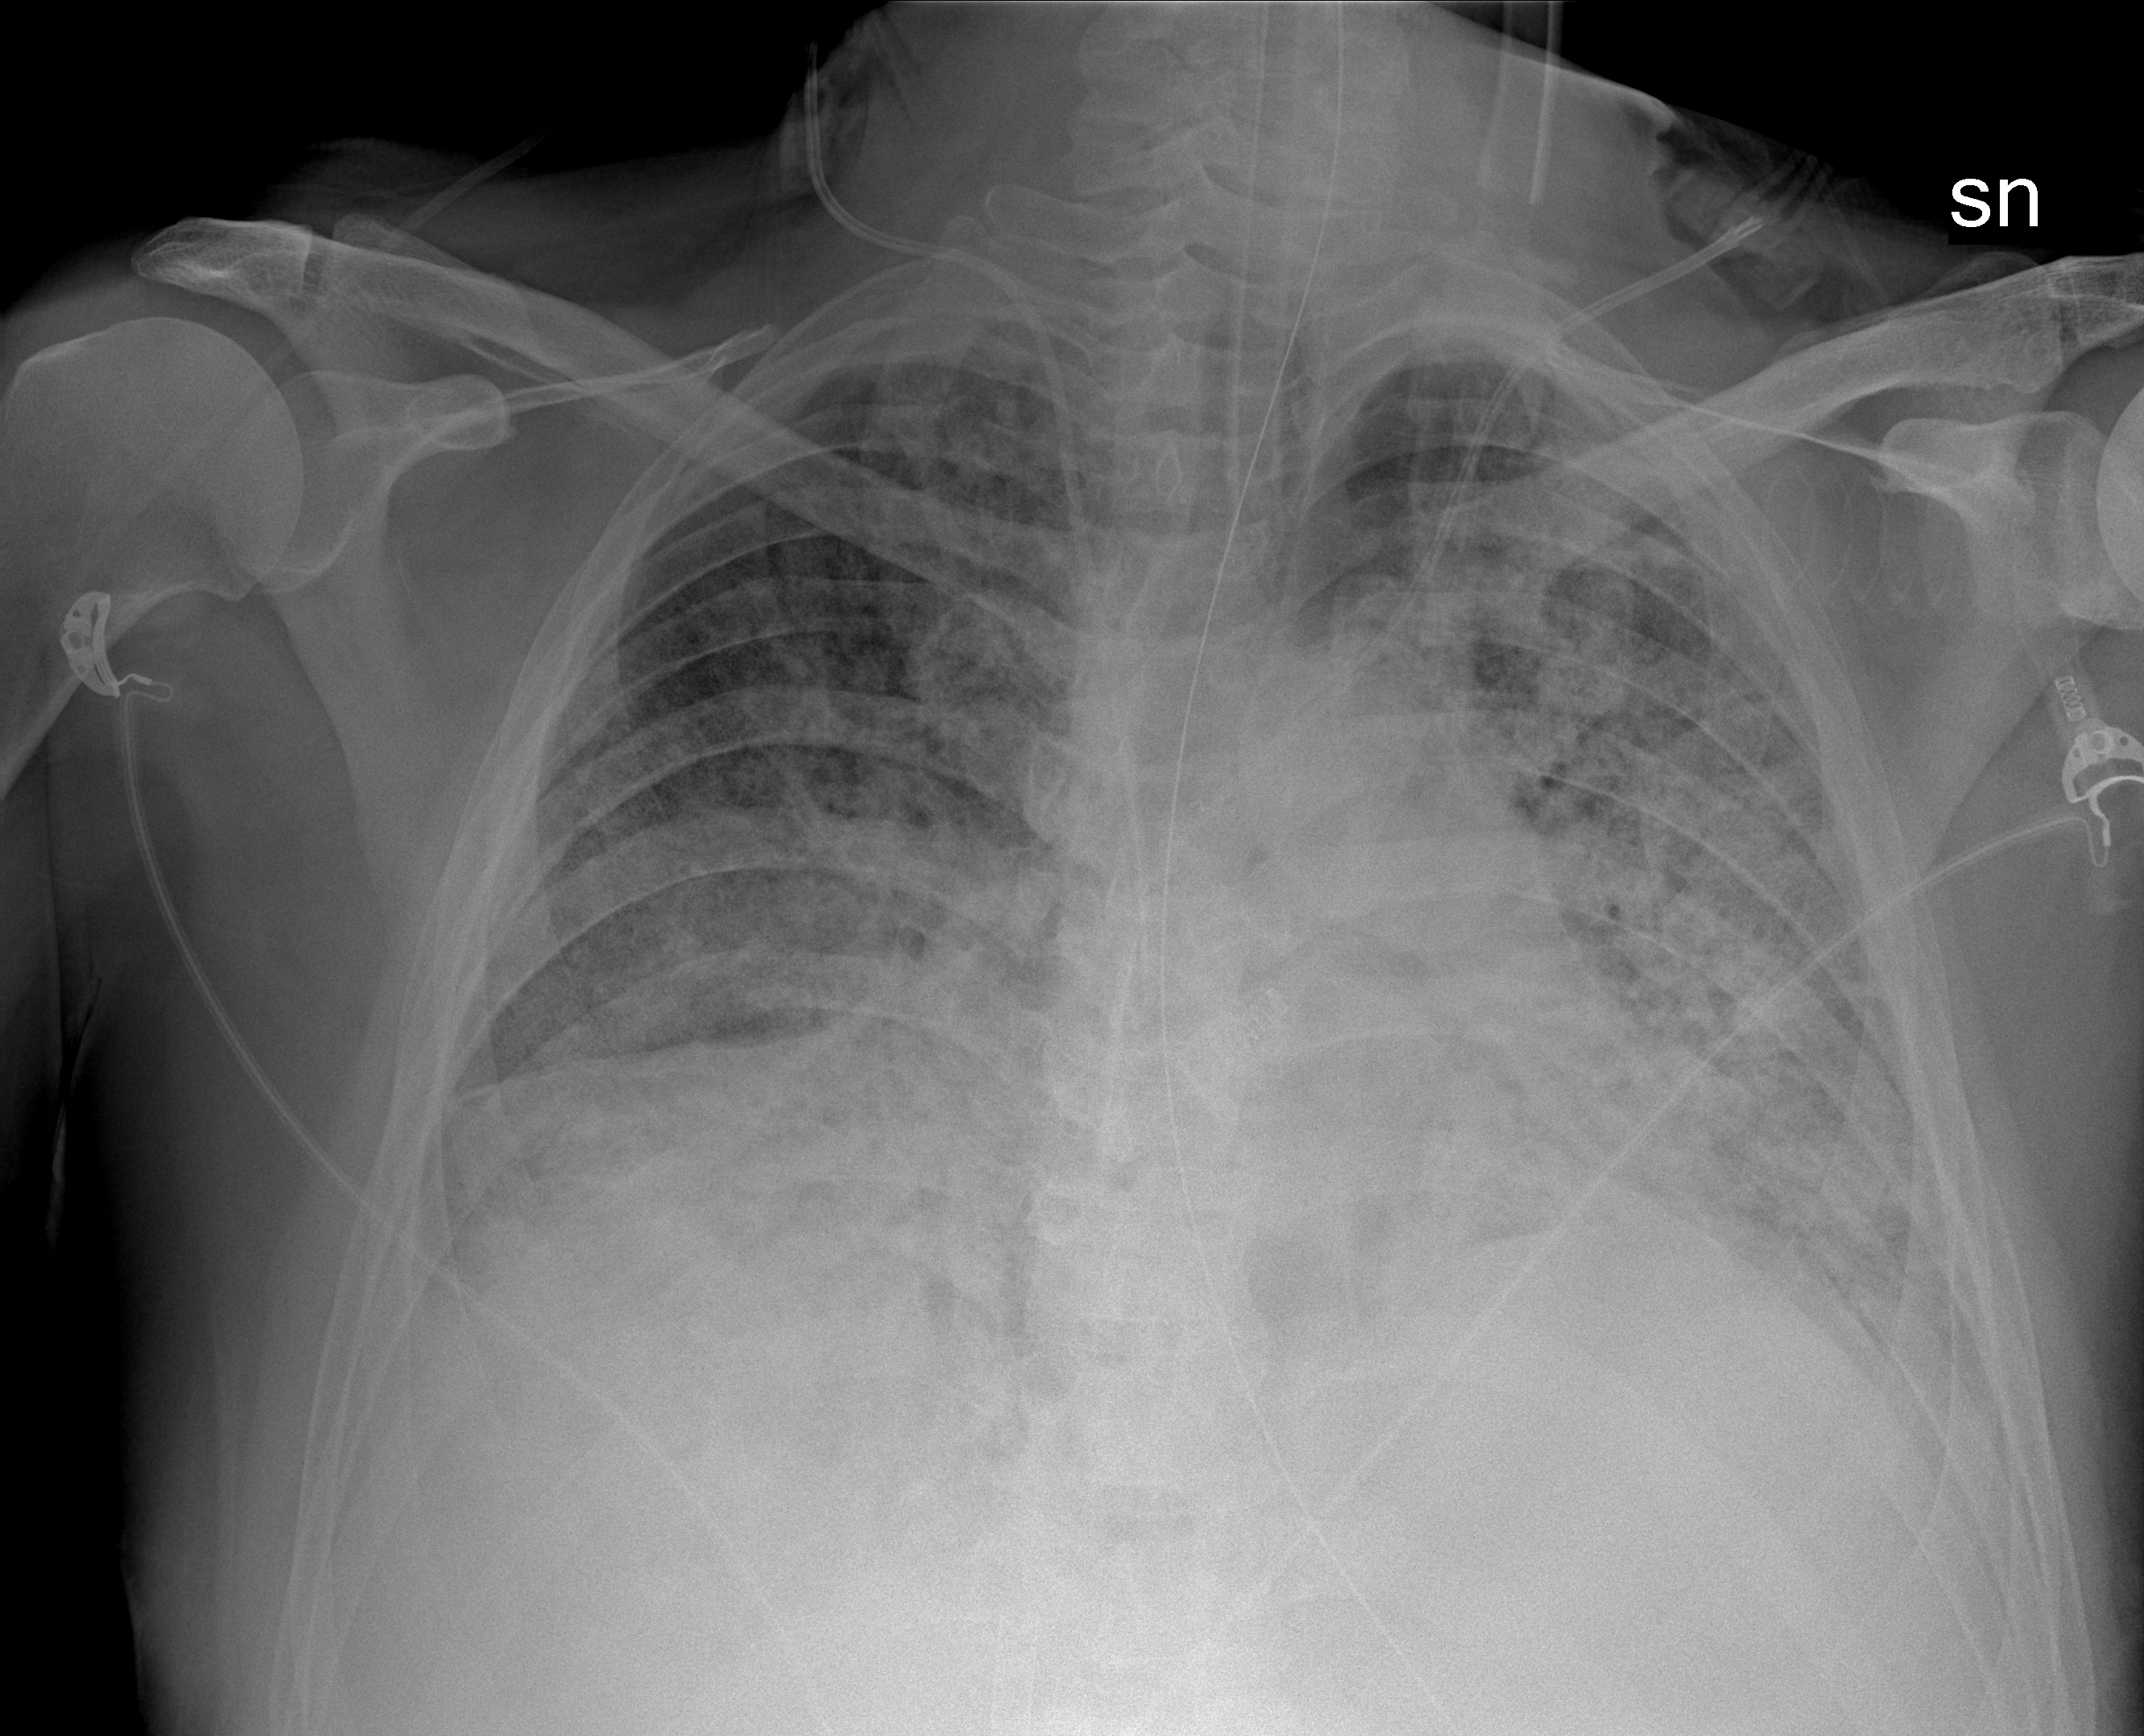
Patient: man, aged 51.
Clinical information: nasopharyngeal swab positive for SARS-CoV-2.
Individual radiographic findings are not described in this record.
Examination: chest radiograph, single anteroposterior (AP) view.
A radiological abnormality was recorded on review by radiologists.